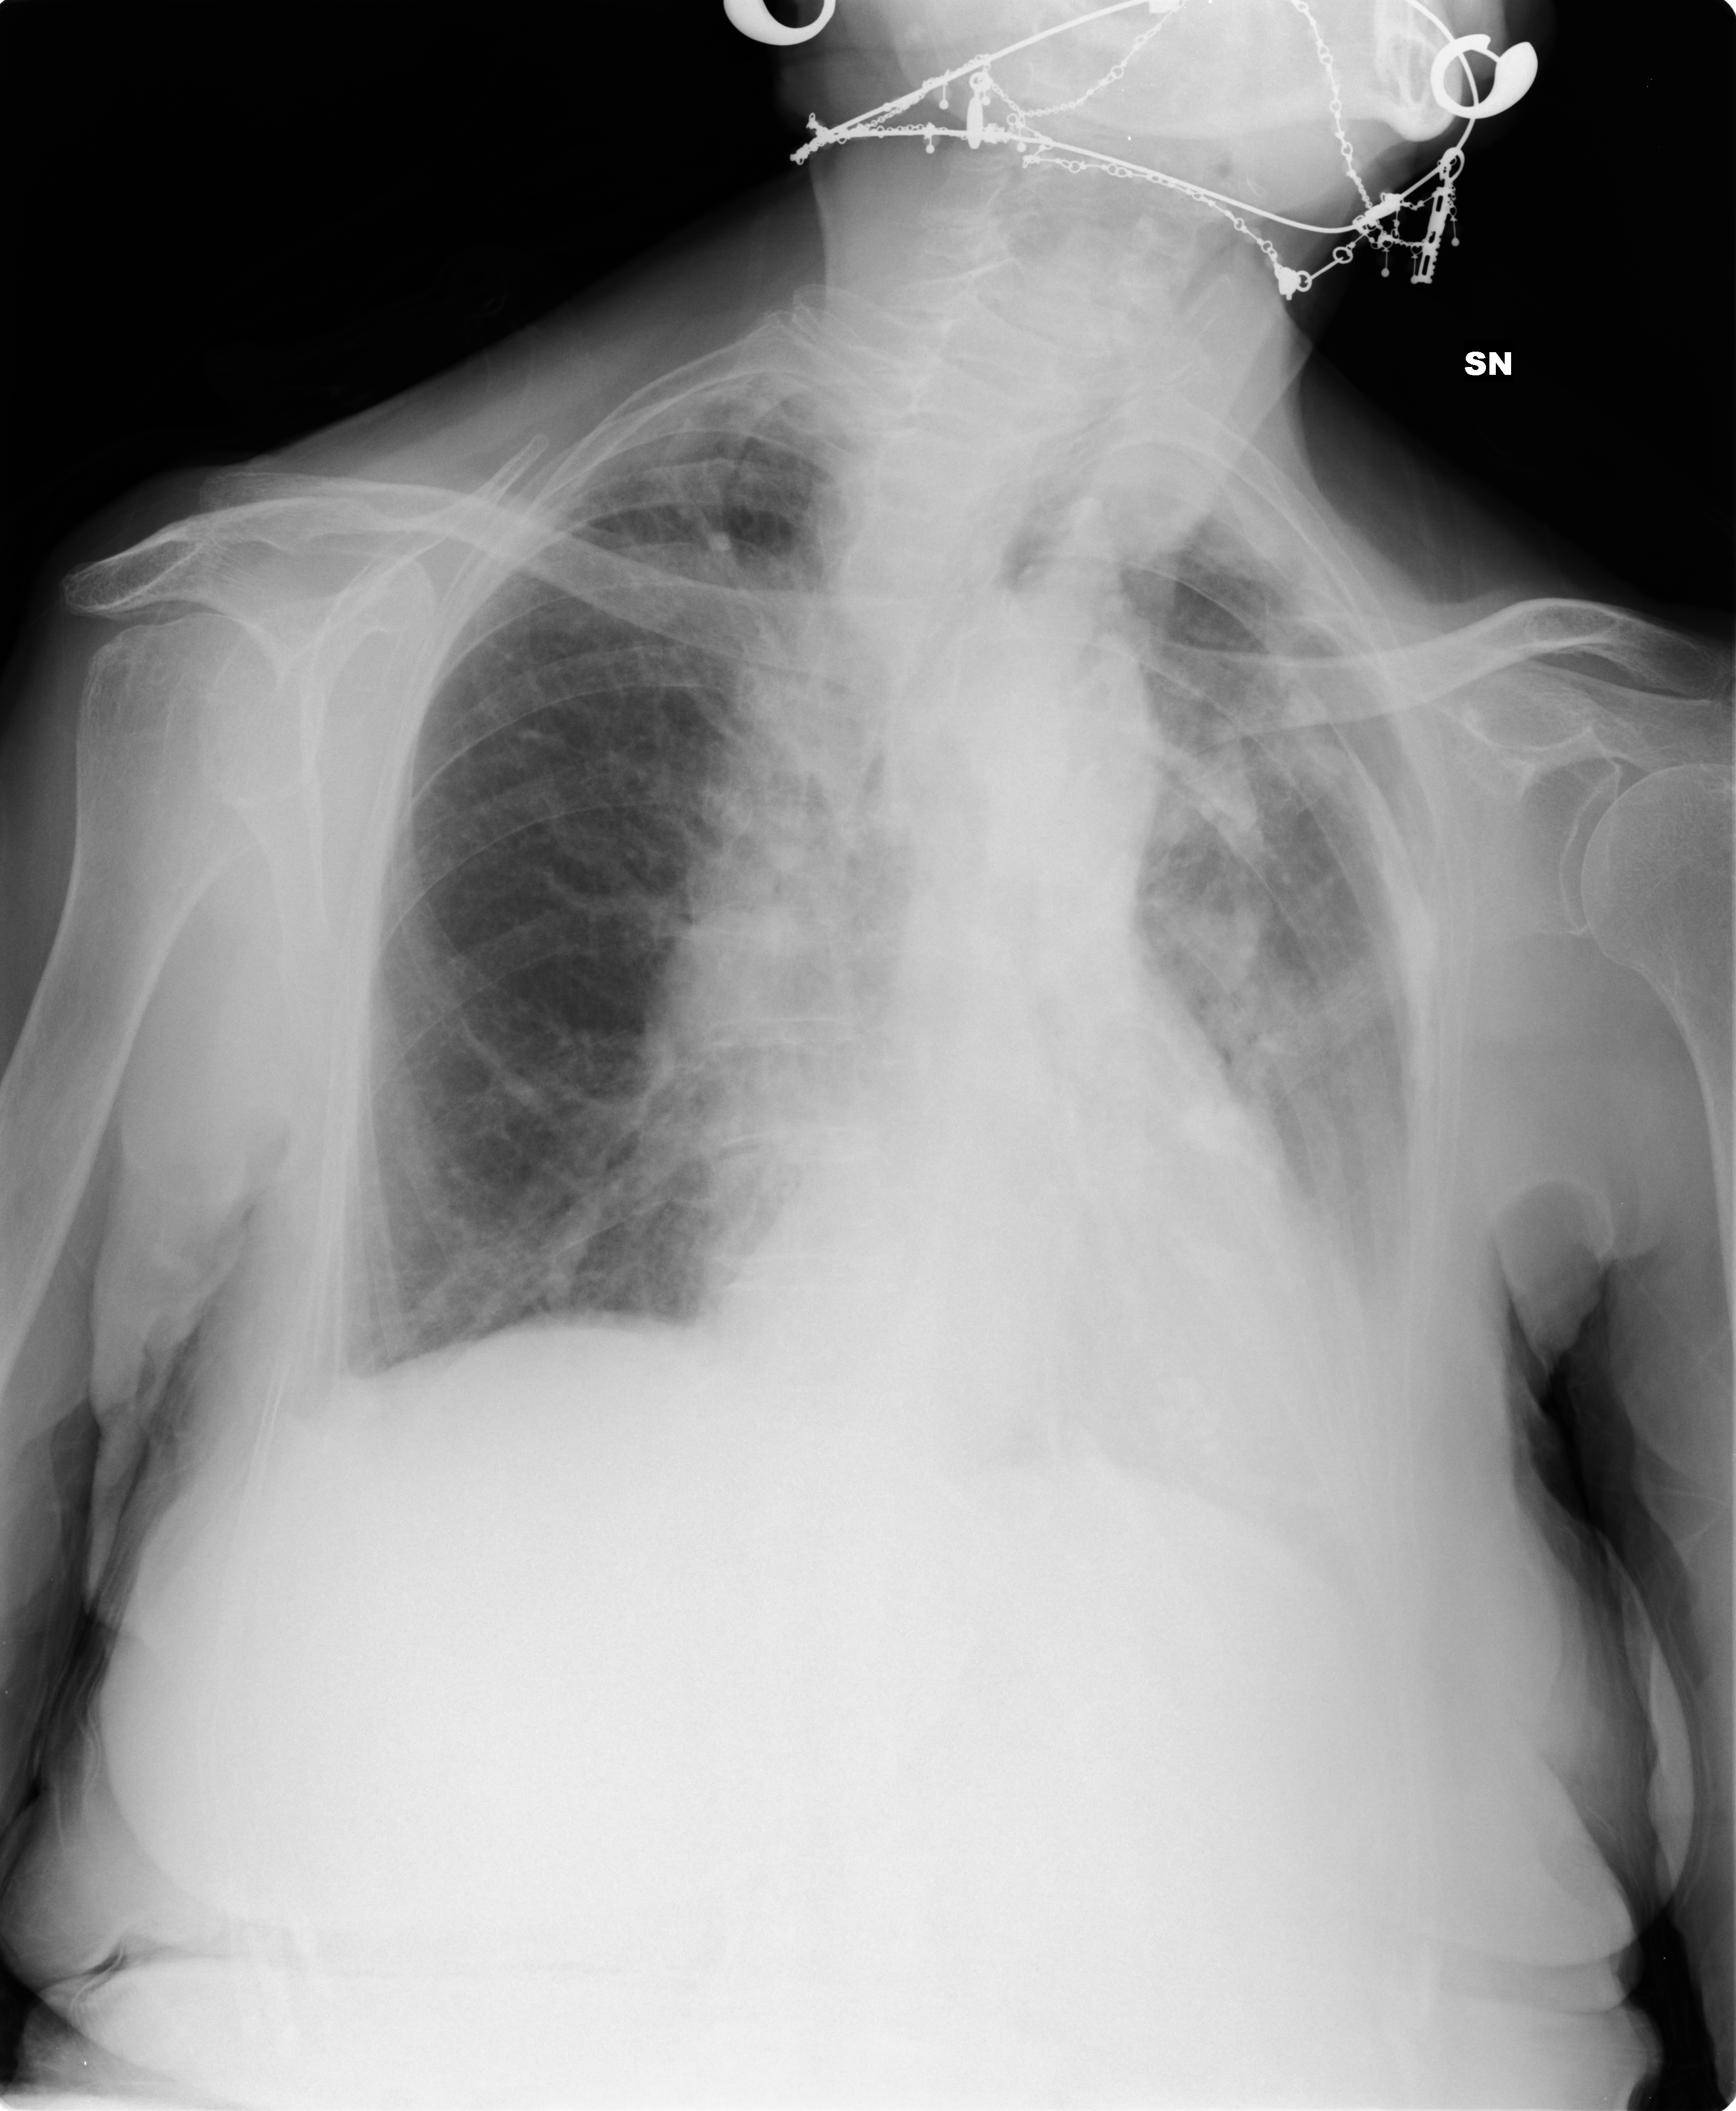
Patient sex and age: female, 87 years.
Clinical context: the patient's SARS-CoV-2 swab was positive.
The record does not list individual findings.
Chest X-ray (CXR).
A radiological abnormality was recorded on review by radiologists.